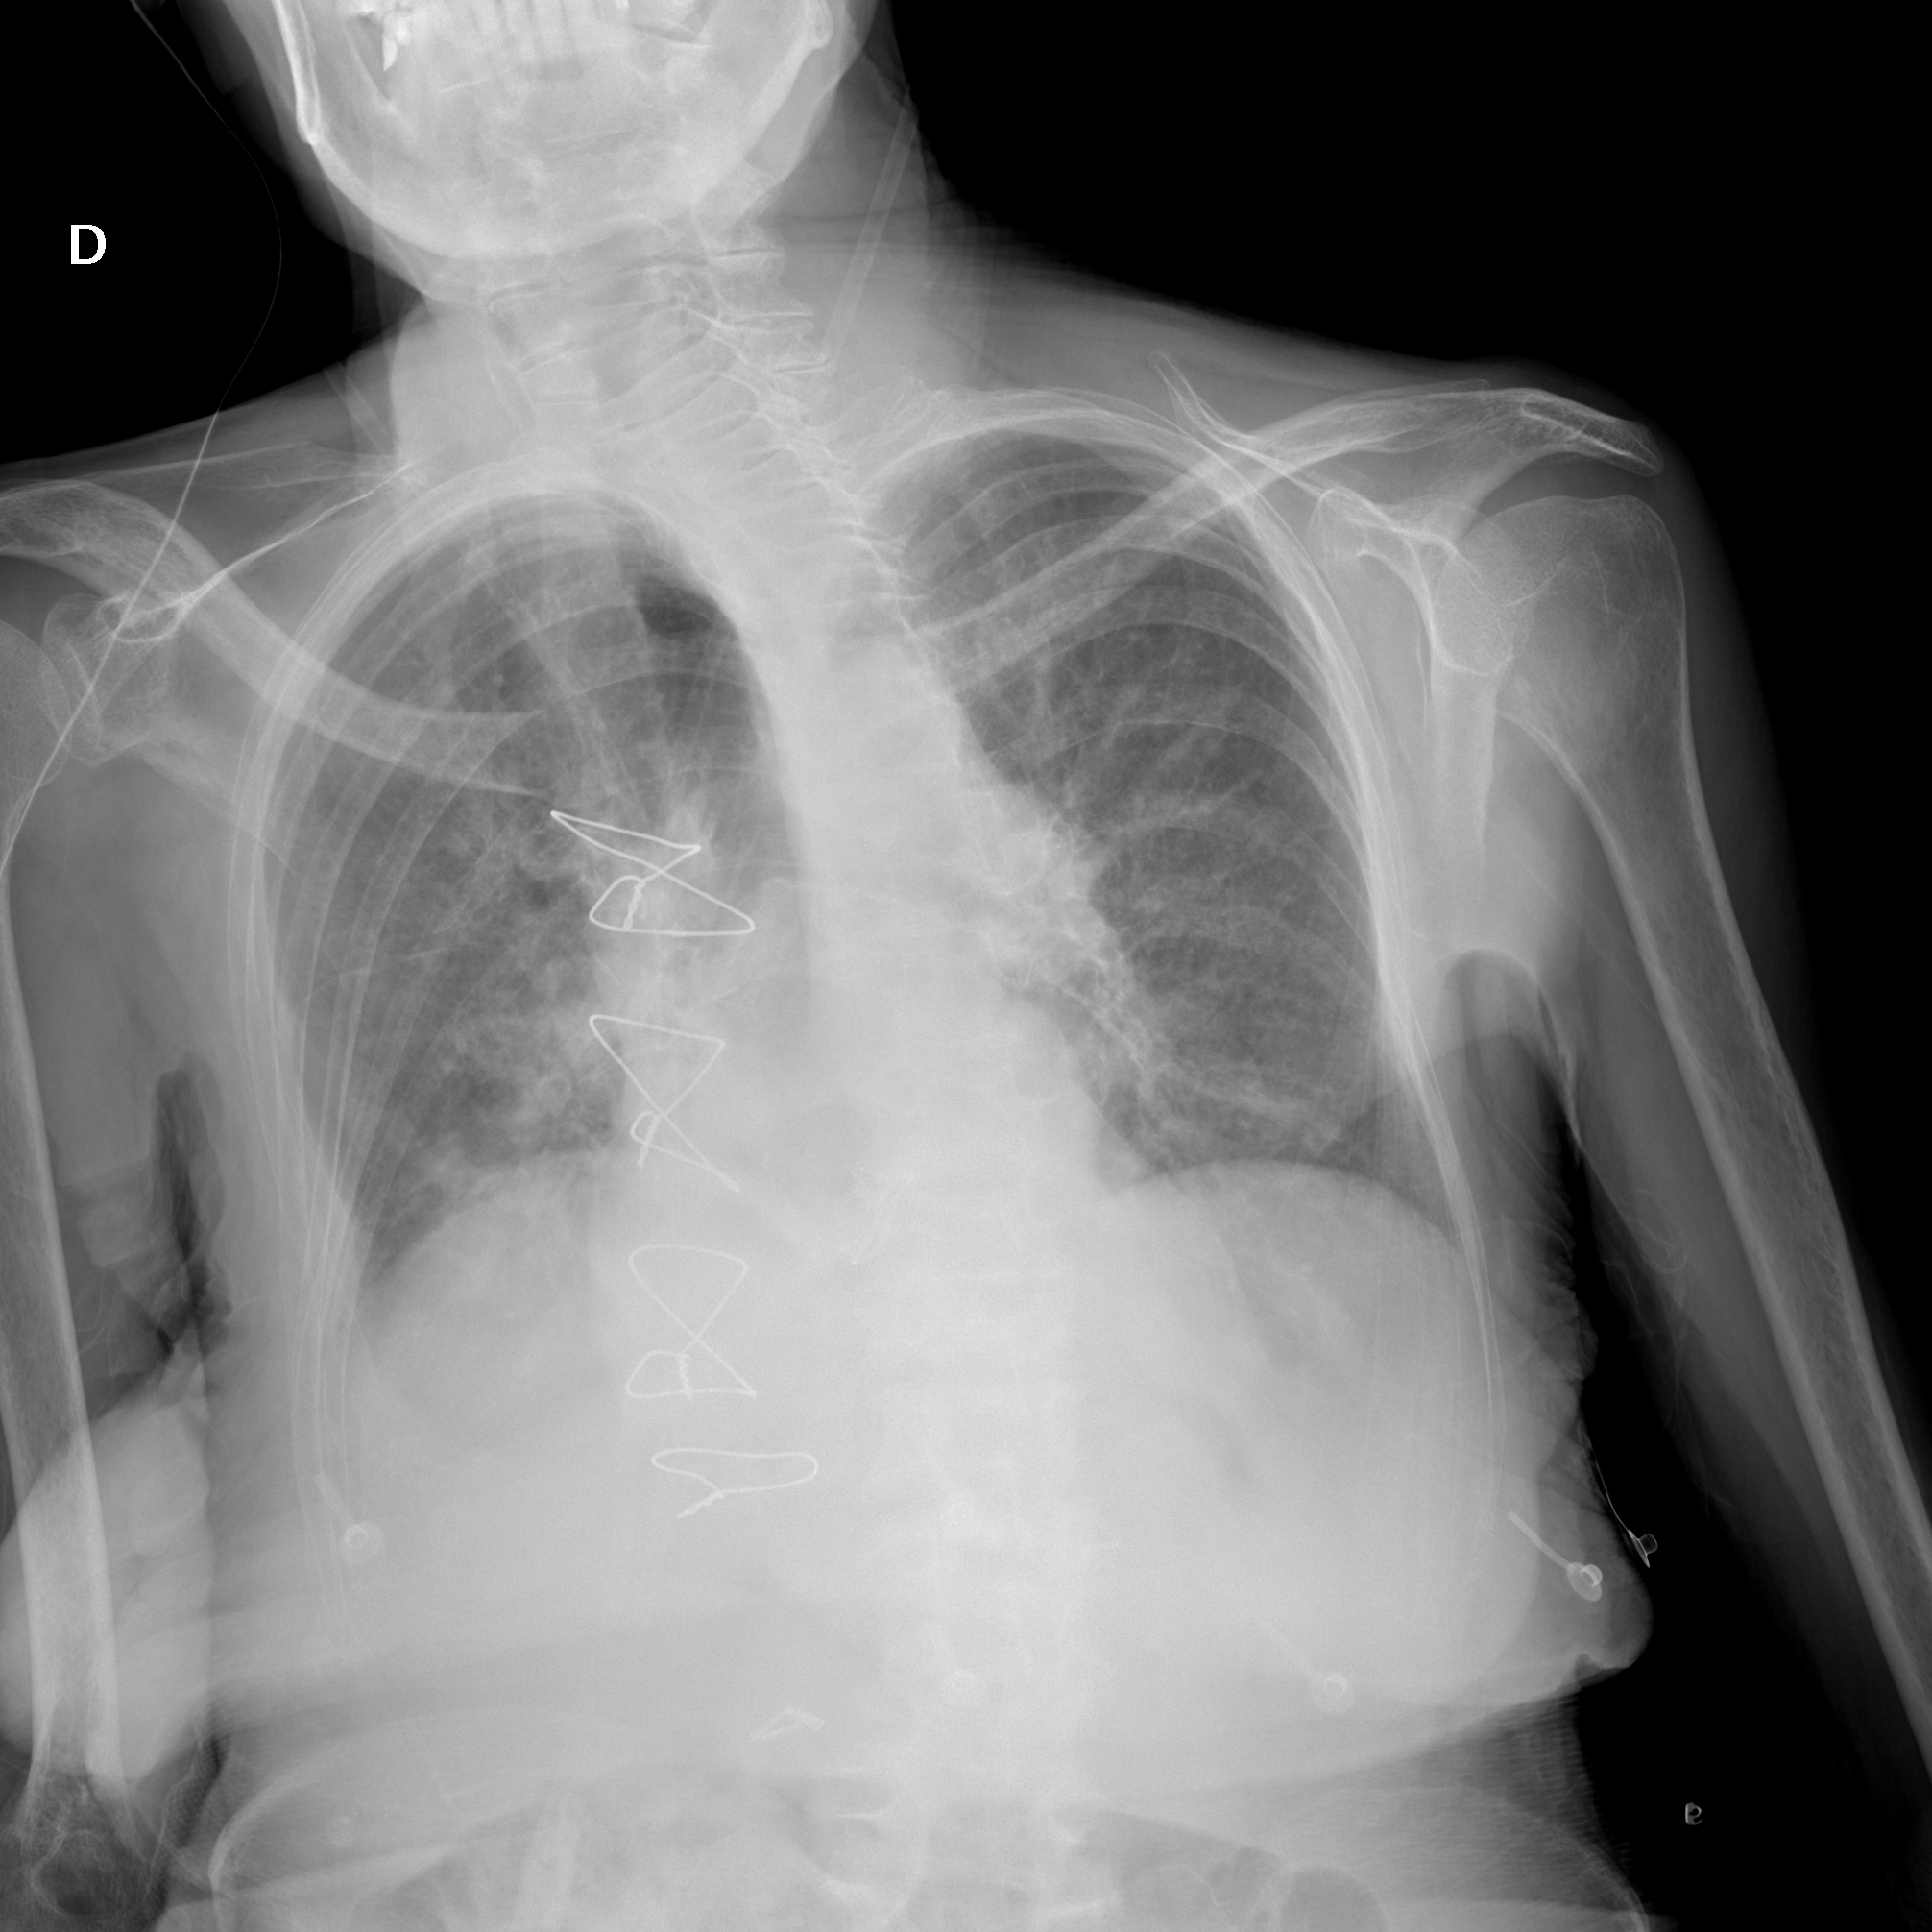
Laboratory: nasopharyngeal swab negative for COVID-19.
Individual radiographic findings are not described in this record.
Examination: chest radiograph, single AP view.
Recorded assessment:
Abnormal finding present.